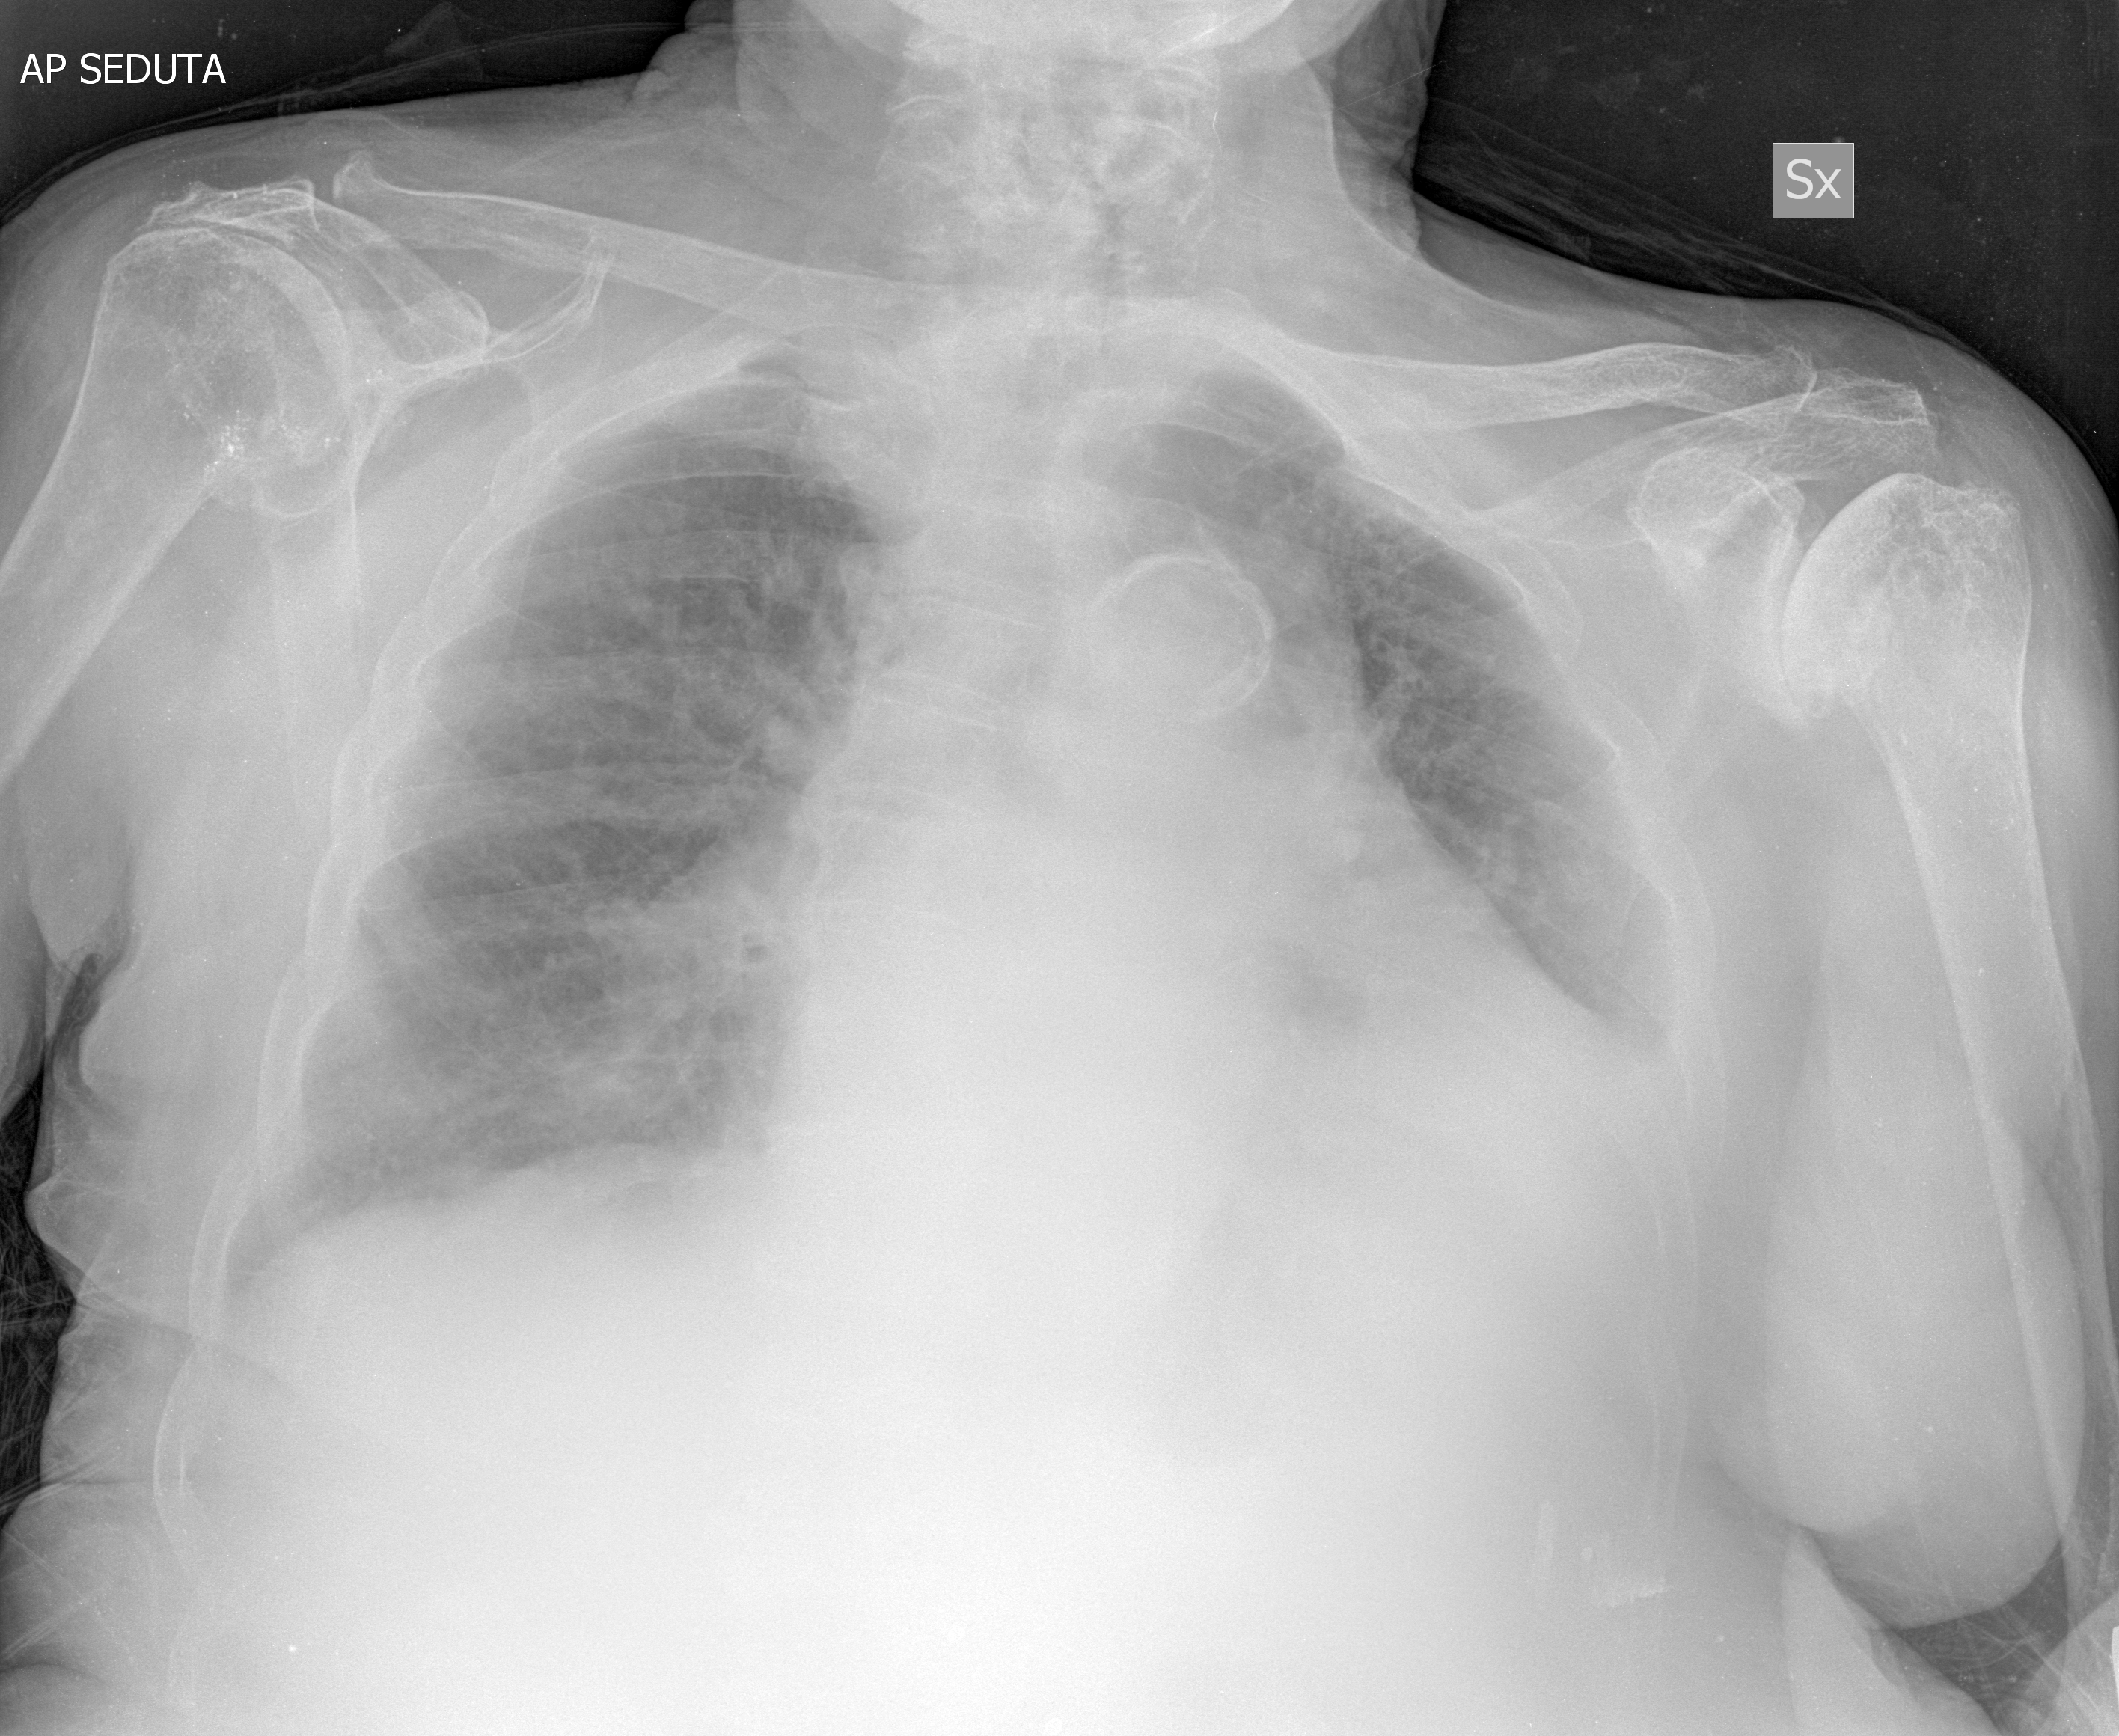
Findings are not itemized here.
Chest X-ray, AP (anteroposterior) projection.
COVID-19 swab result:
Positive.